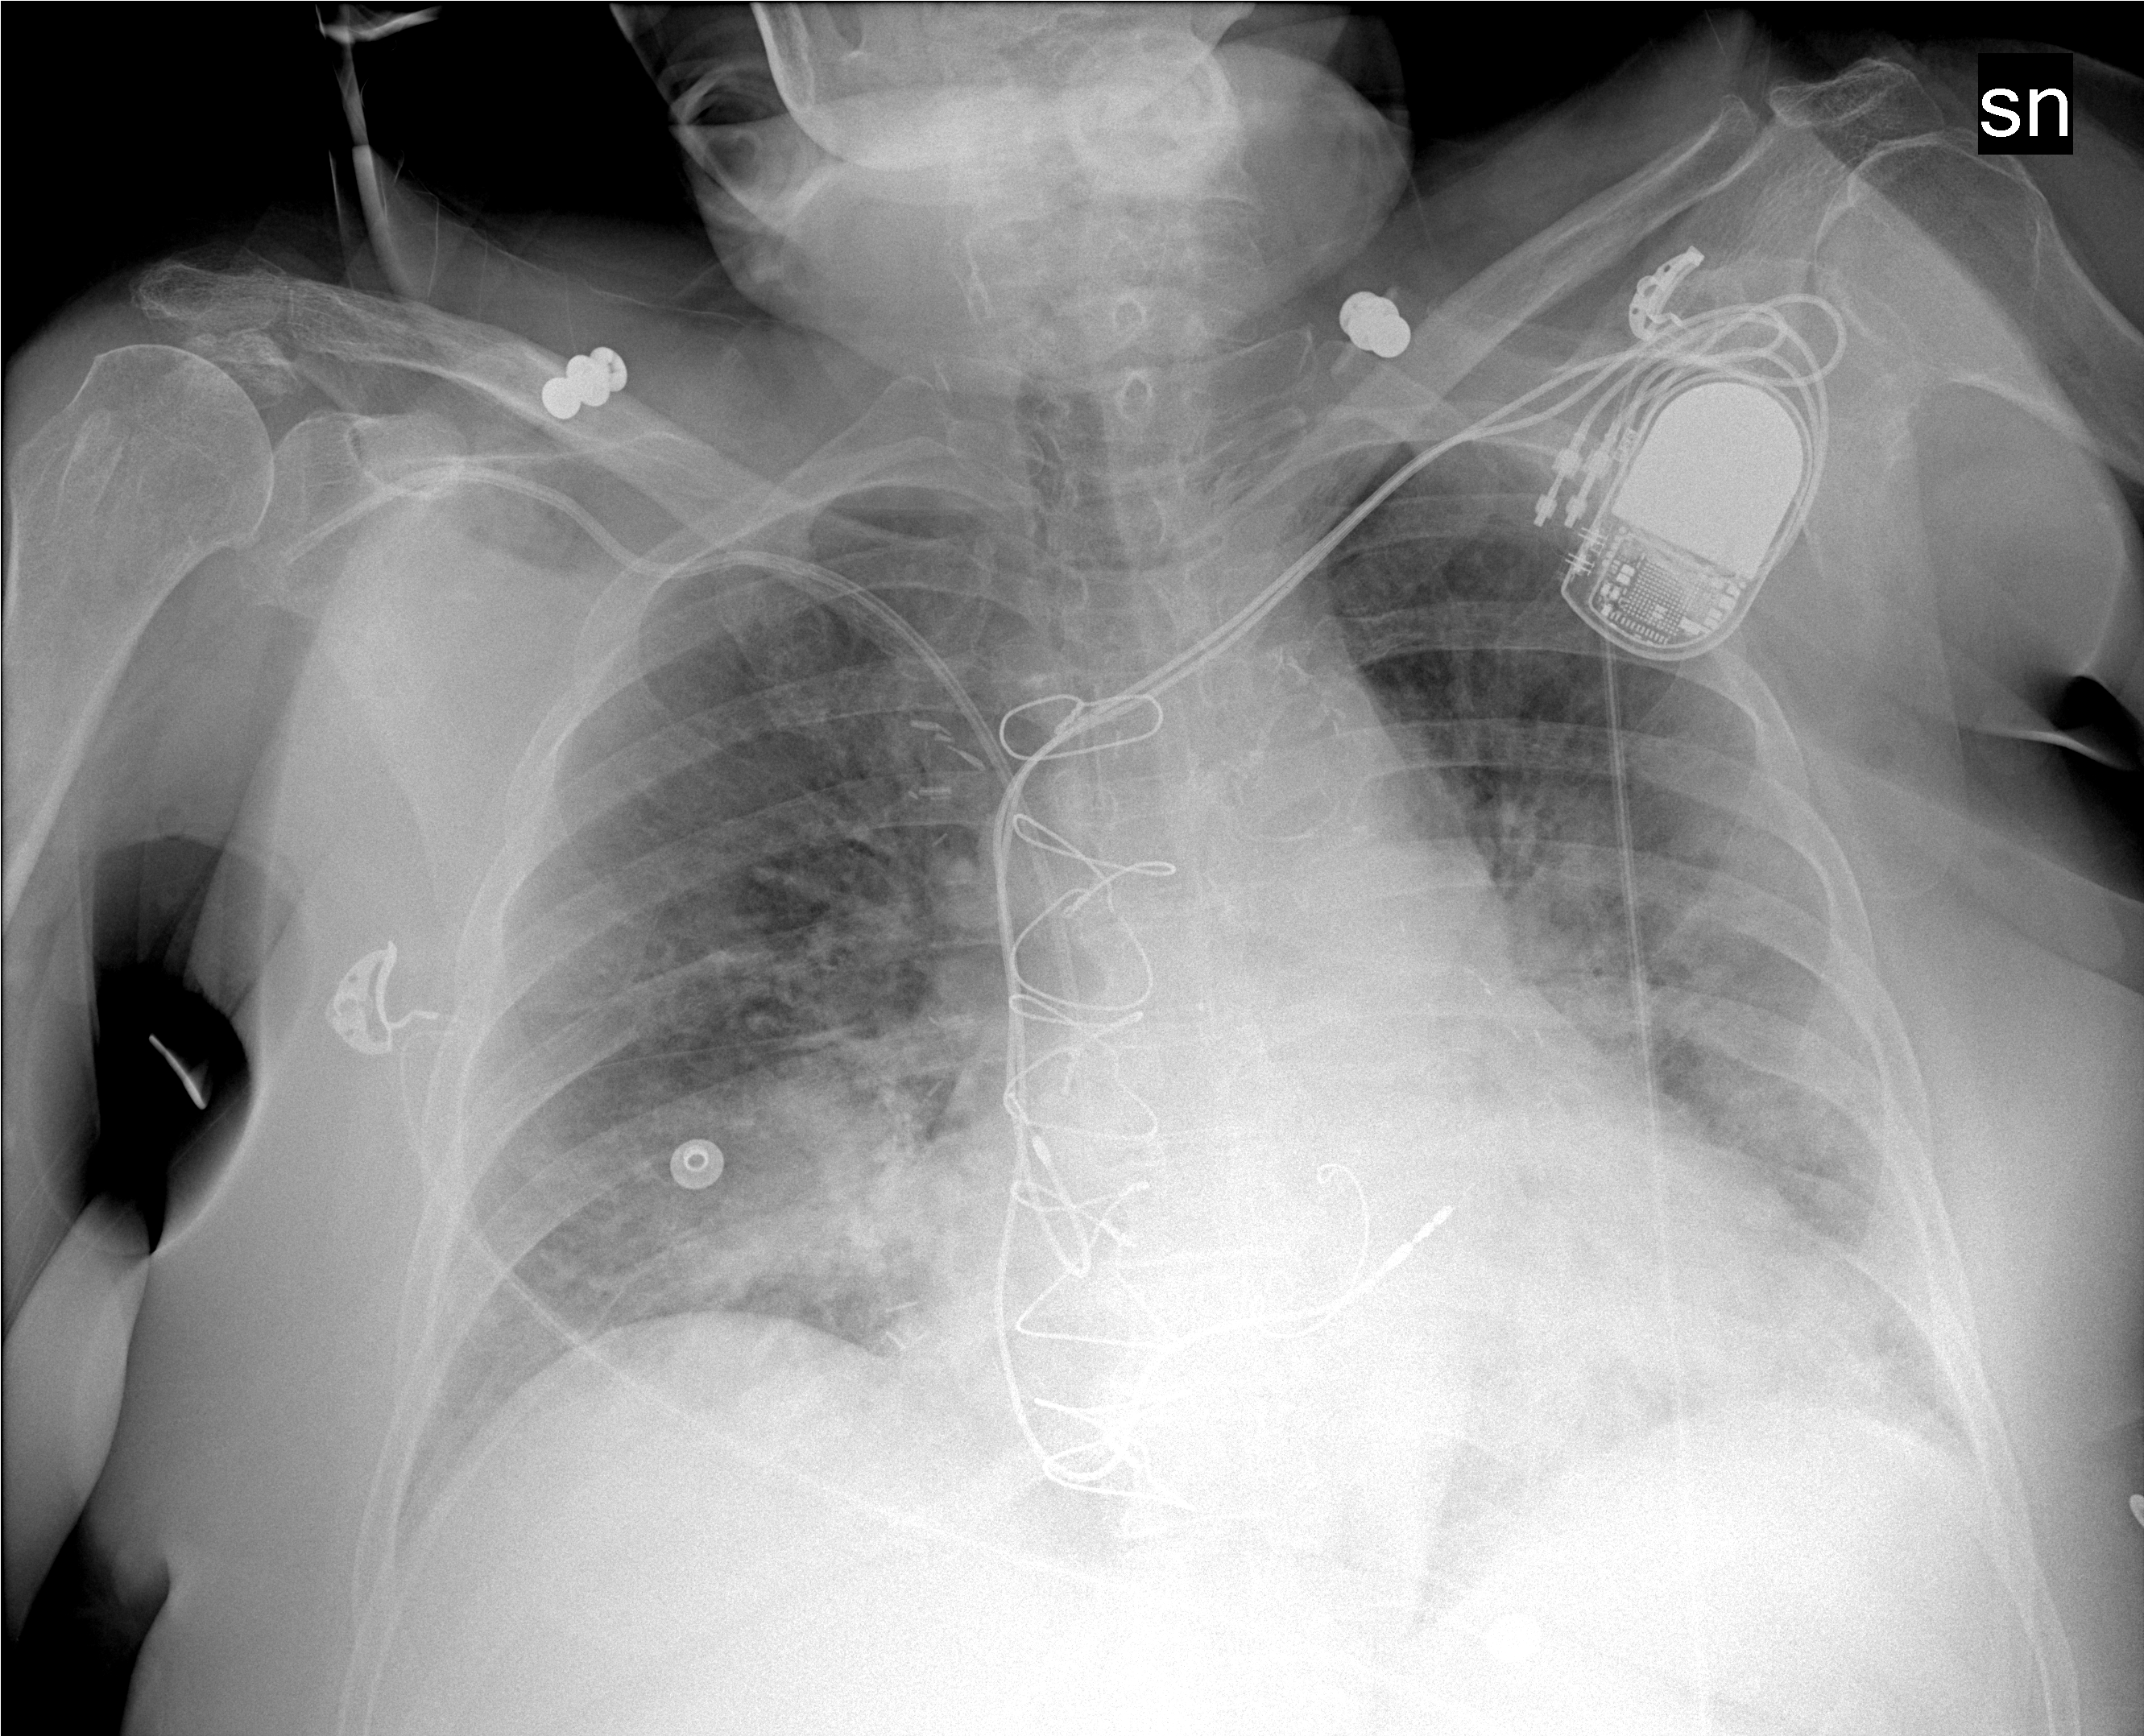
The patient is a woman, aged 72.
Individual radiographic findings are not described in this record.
Examination: chest radiograph, single AP (anteroposterior) view.
SARS-CoV-2 swab:
Positive.
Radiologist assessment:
Abnormal finding present.